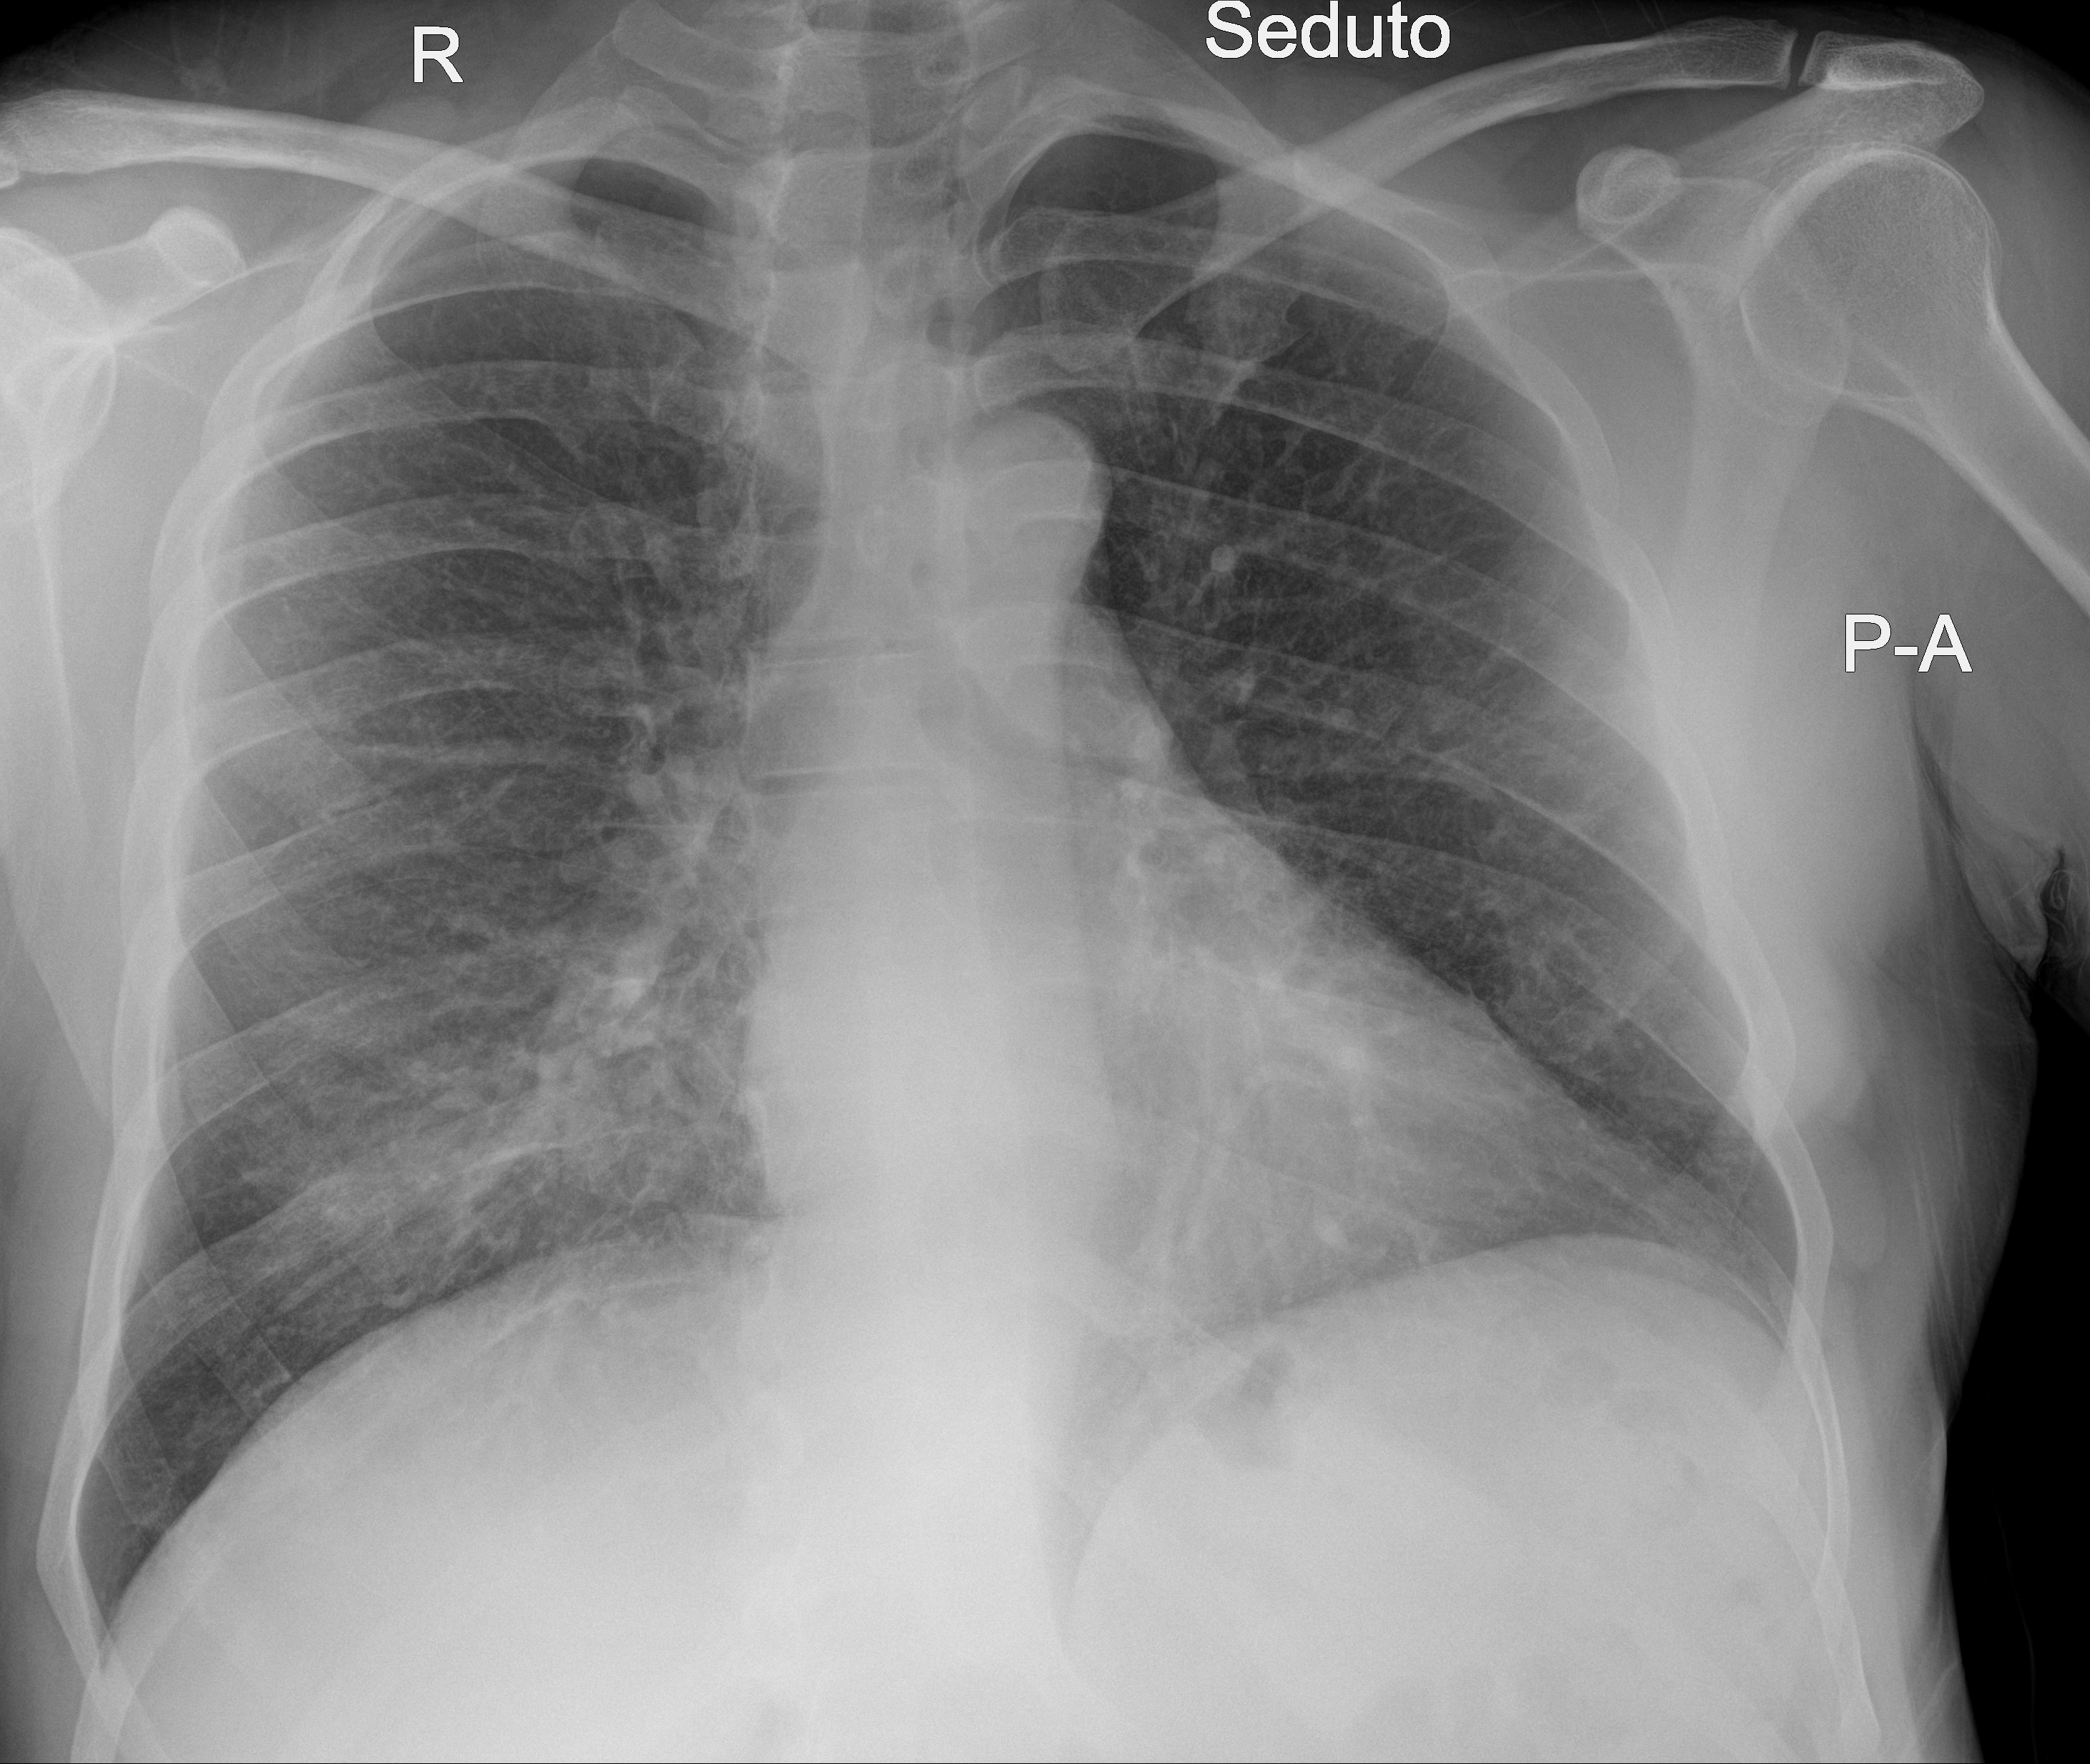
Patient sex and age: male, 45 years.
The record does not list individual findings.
Plain film of the chest, PA (posteroanterior) view.
COVID-19 swab result:
Positive.